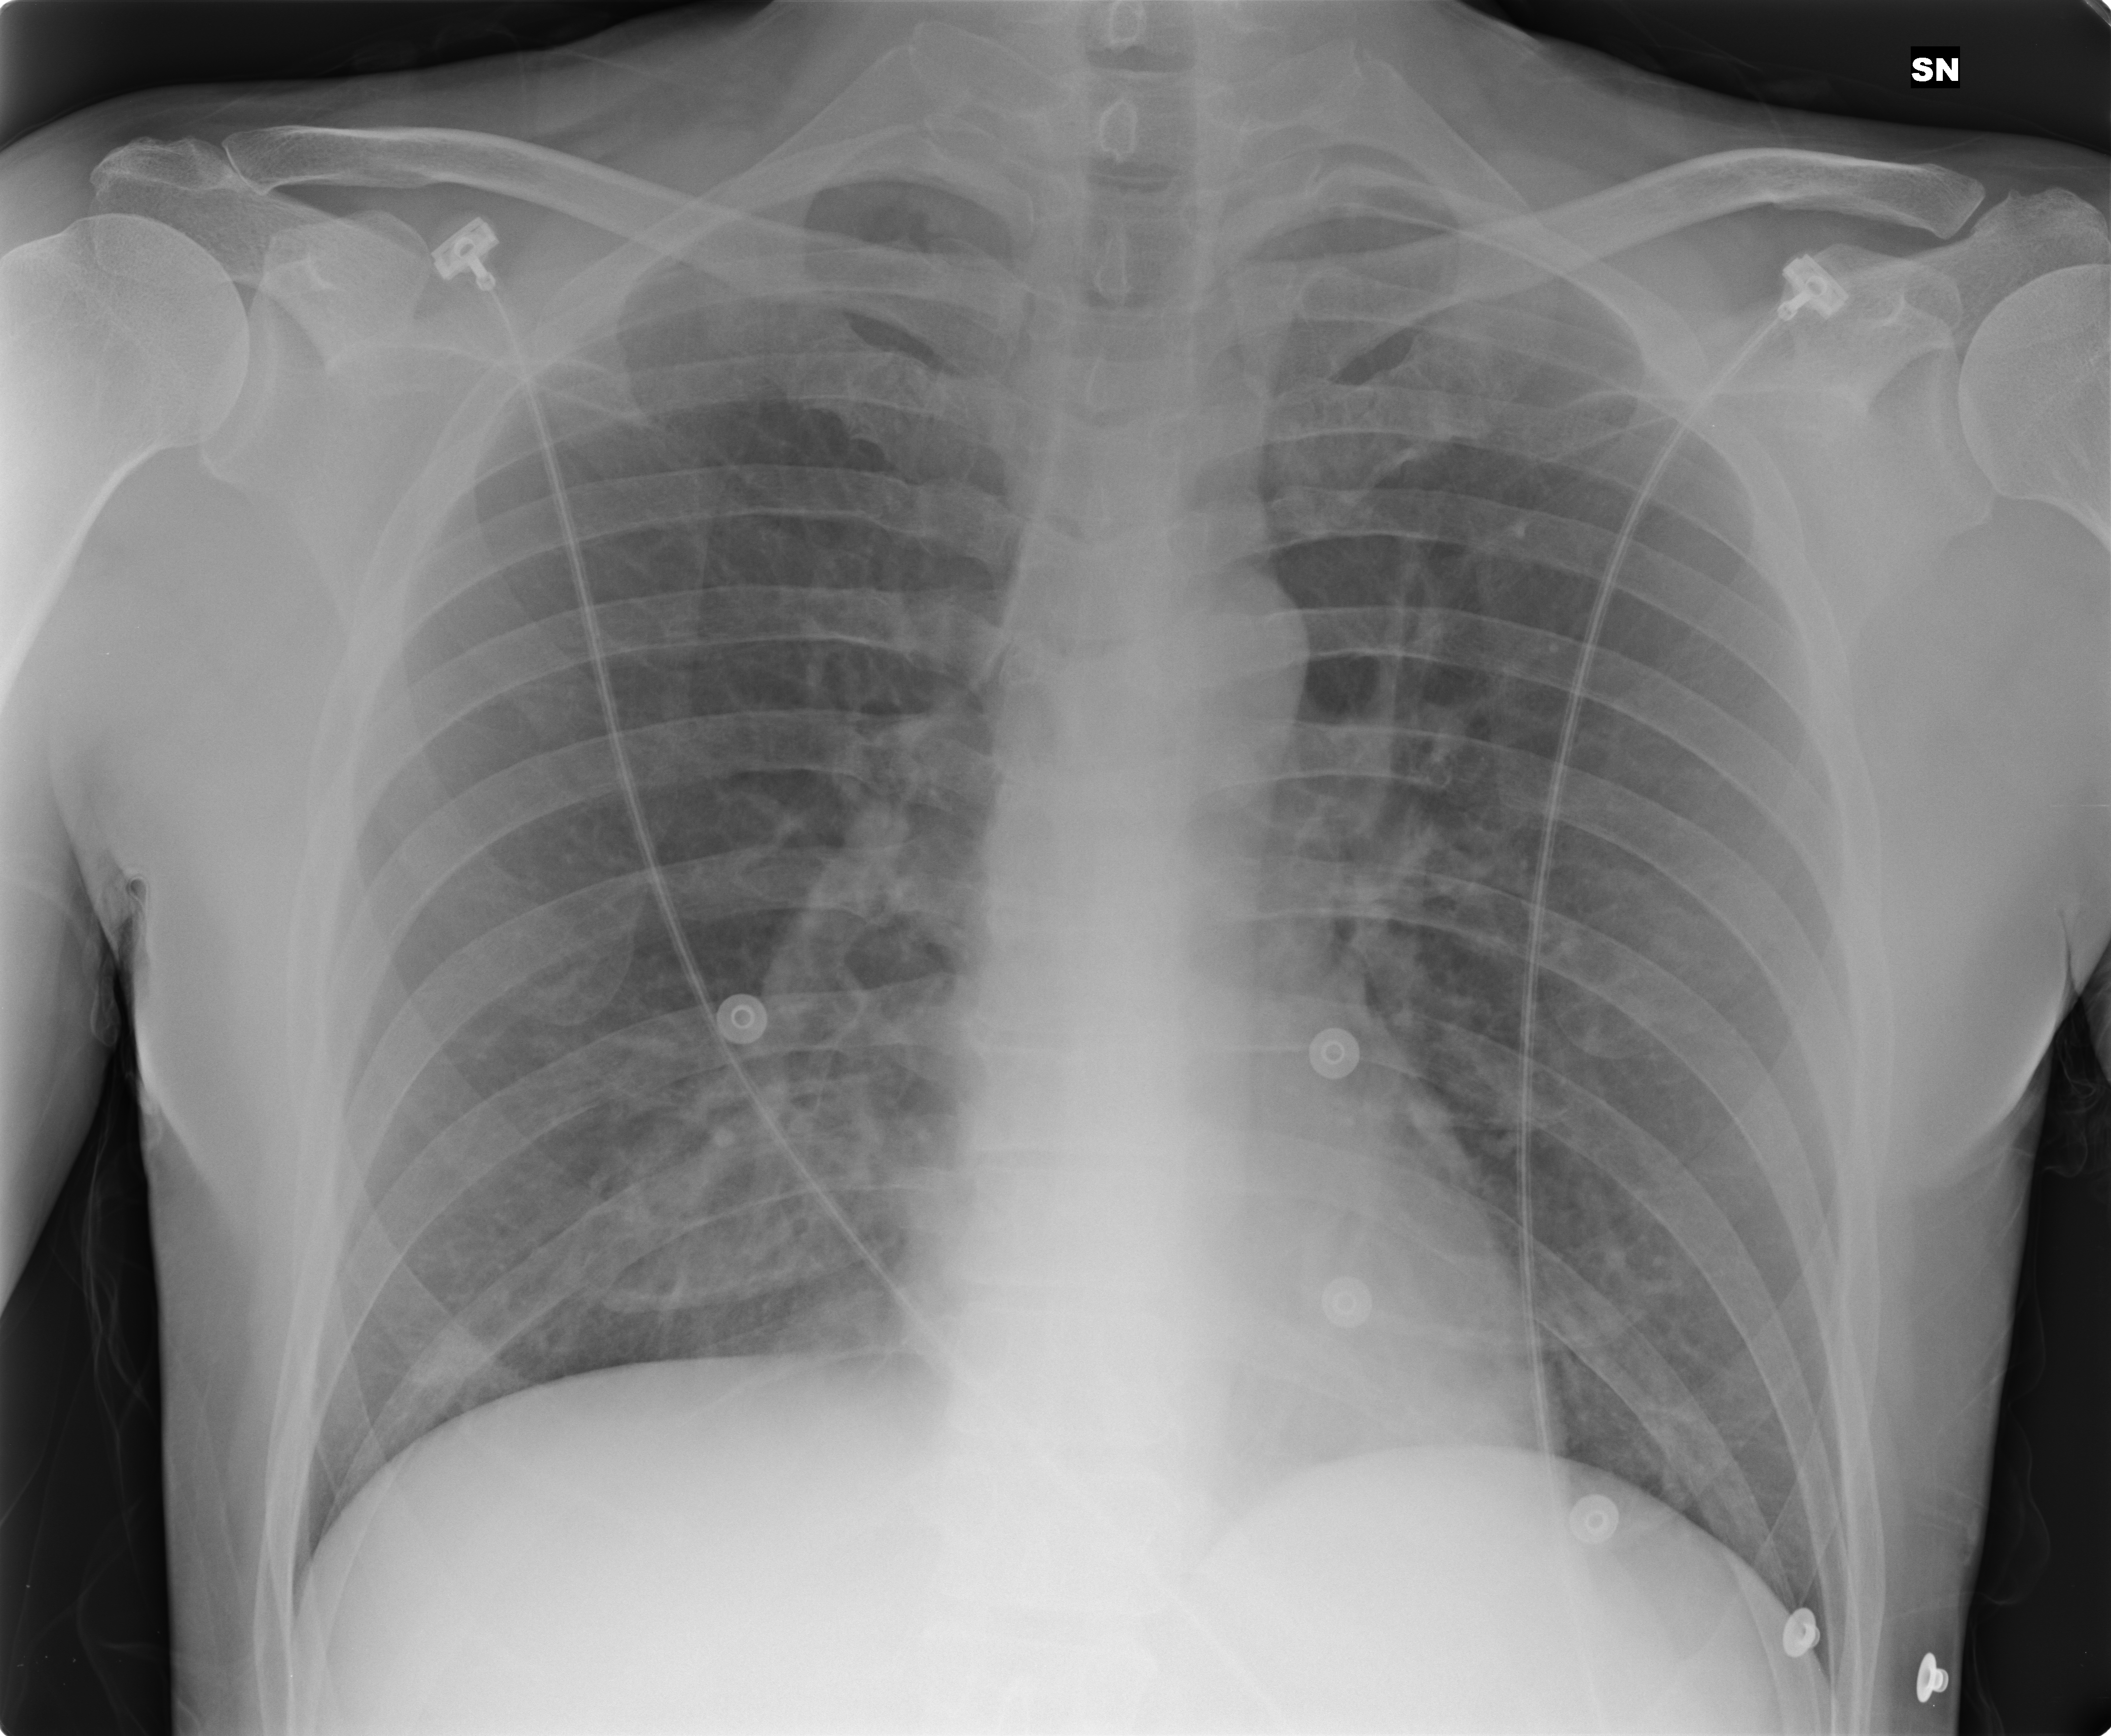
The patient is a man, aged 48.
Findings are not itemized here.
Chest radiograph.
Laboratory testing of a nasopharyngeal swab was positive for SARS-CoV-2.
Review by radiologists found no apparent lung pathology.